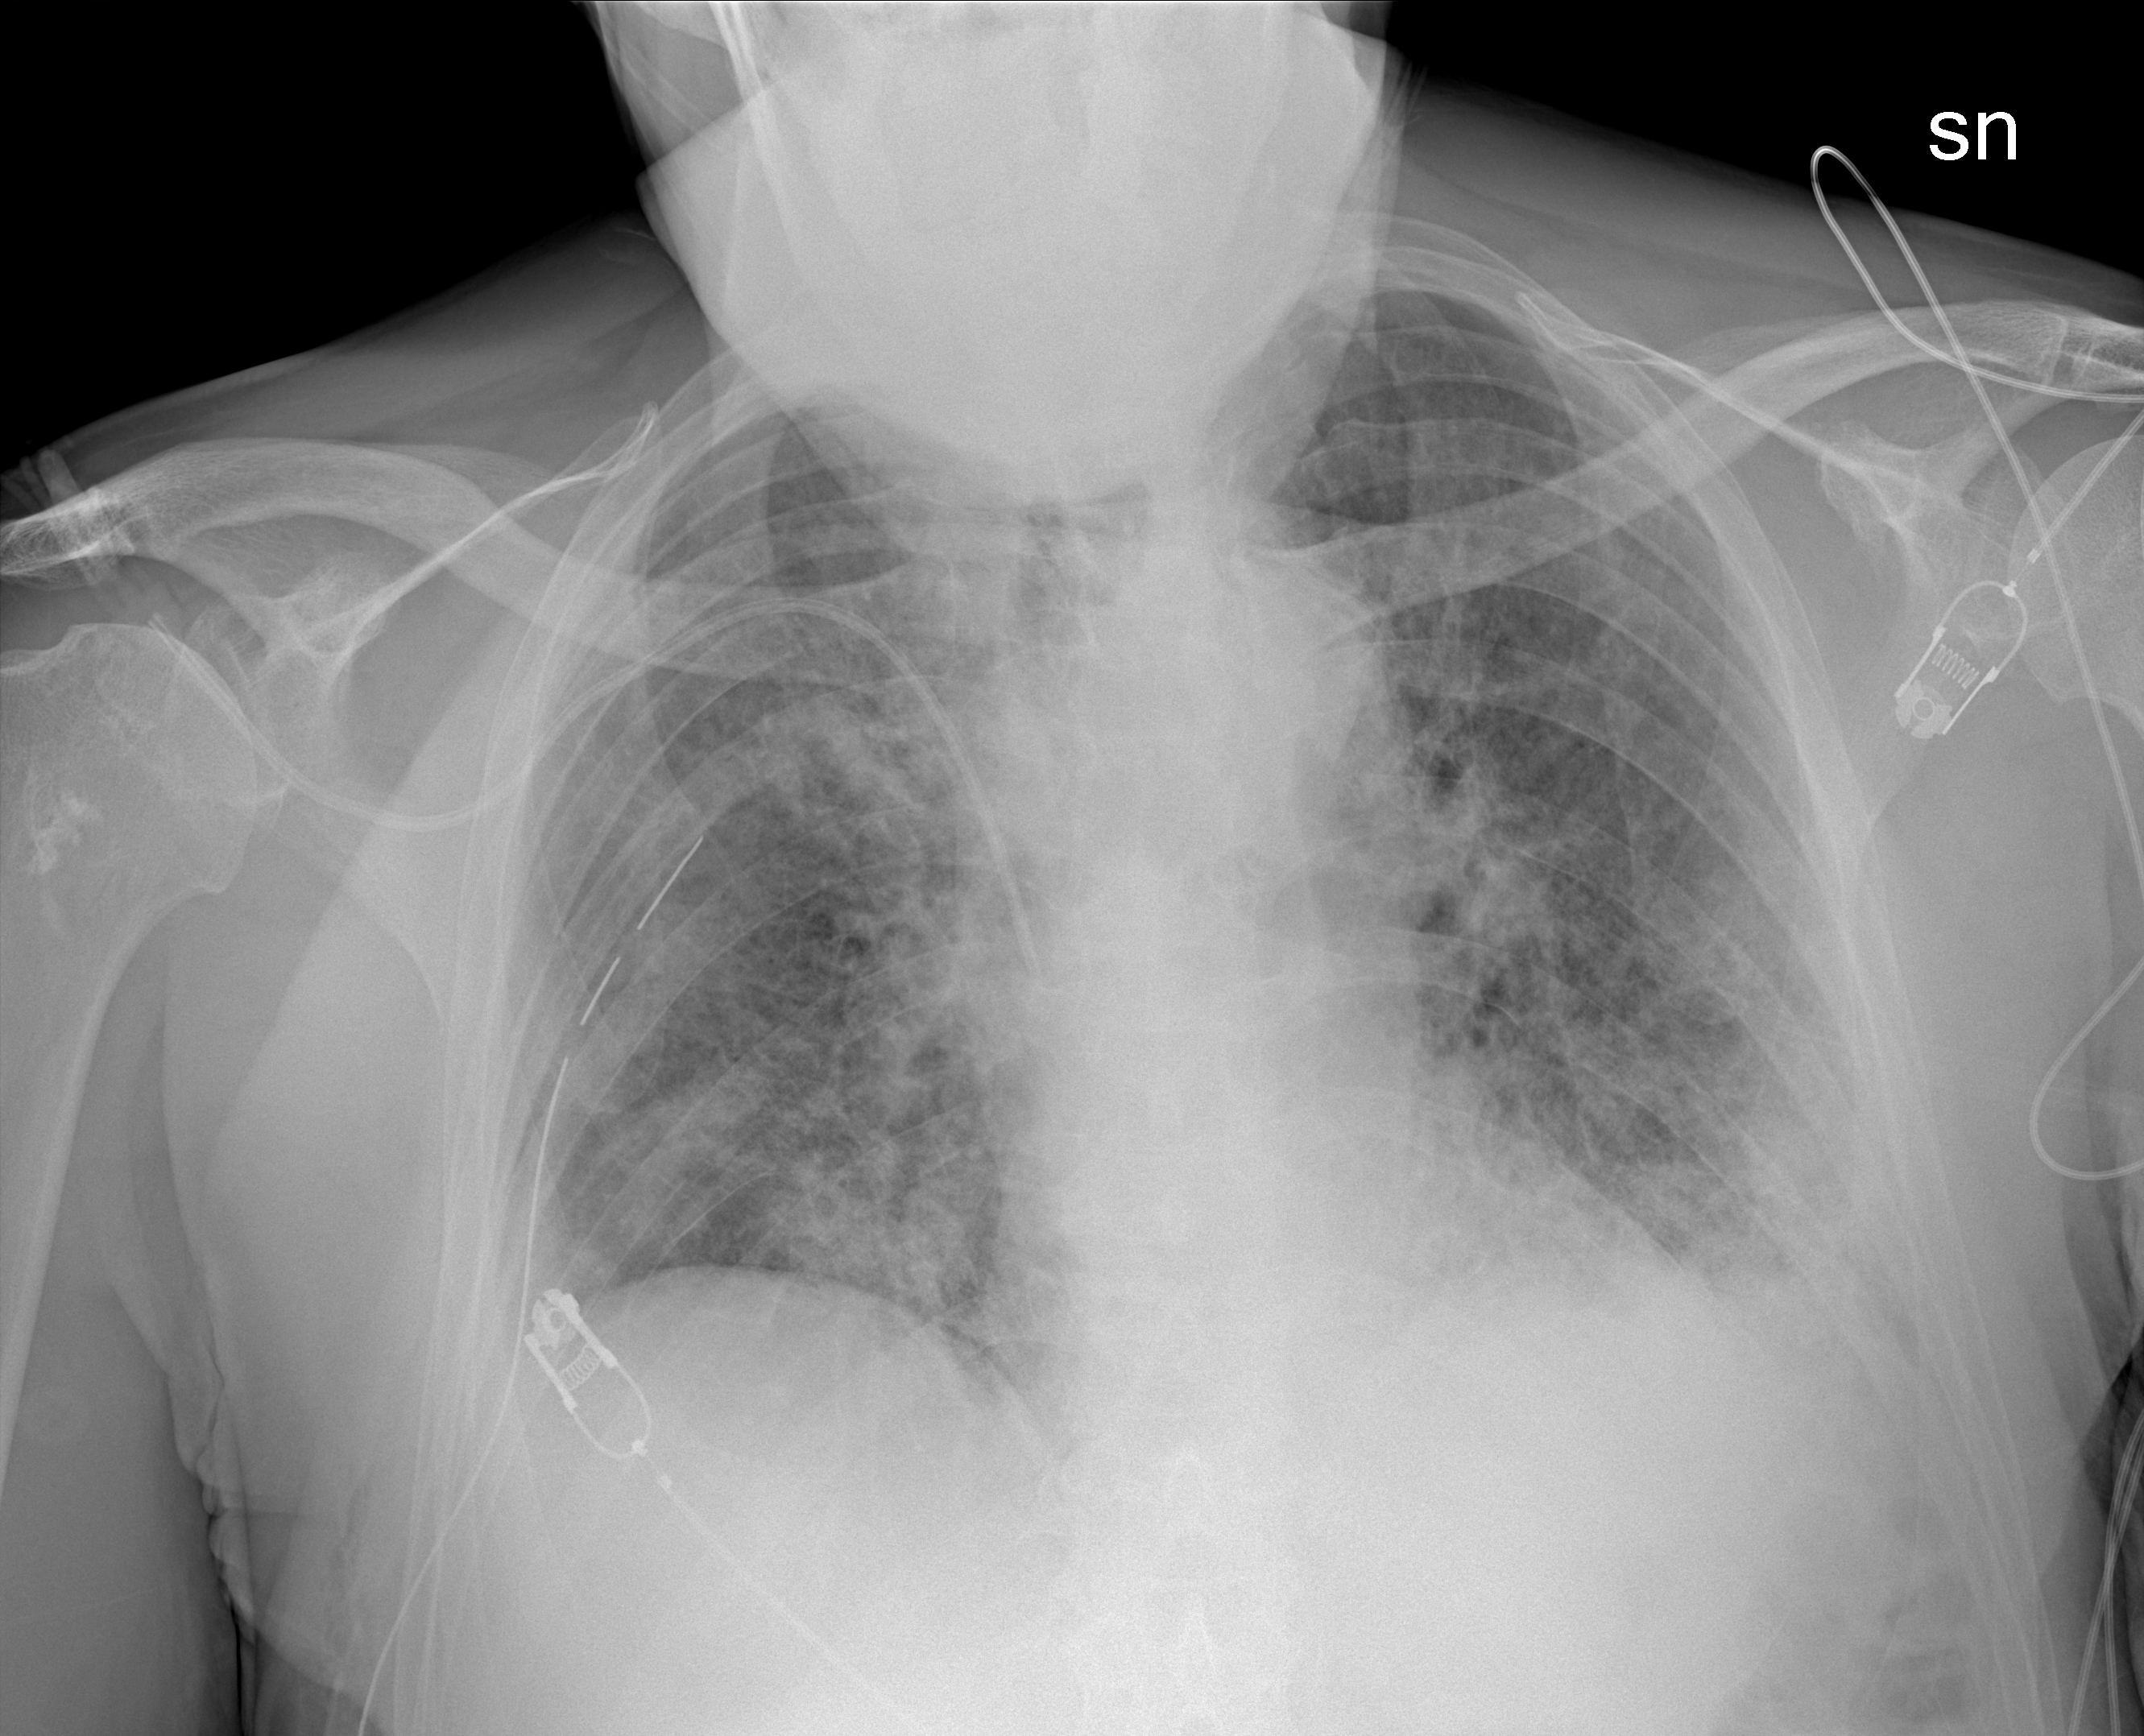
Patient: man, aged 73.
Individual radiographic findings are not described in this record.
This is a chest radiograph in the anteroposterior (AP) projection.
On radiologist review, at least one radiological finding was present.
Laboratory testing of a nasopharyngeal swab was positive for SARS-CoV-2.